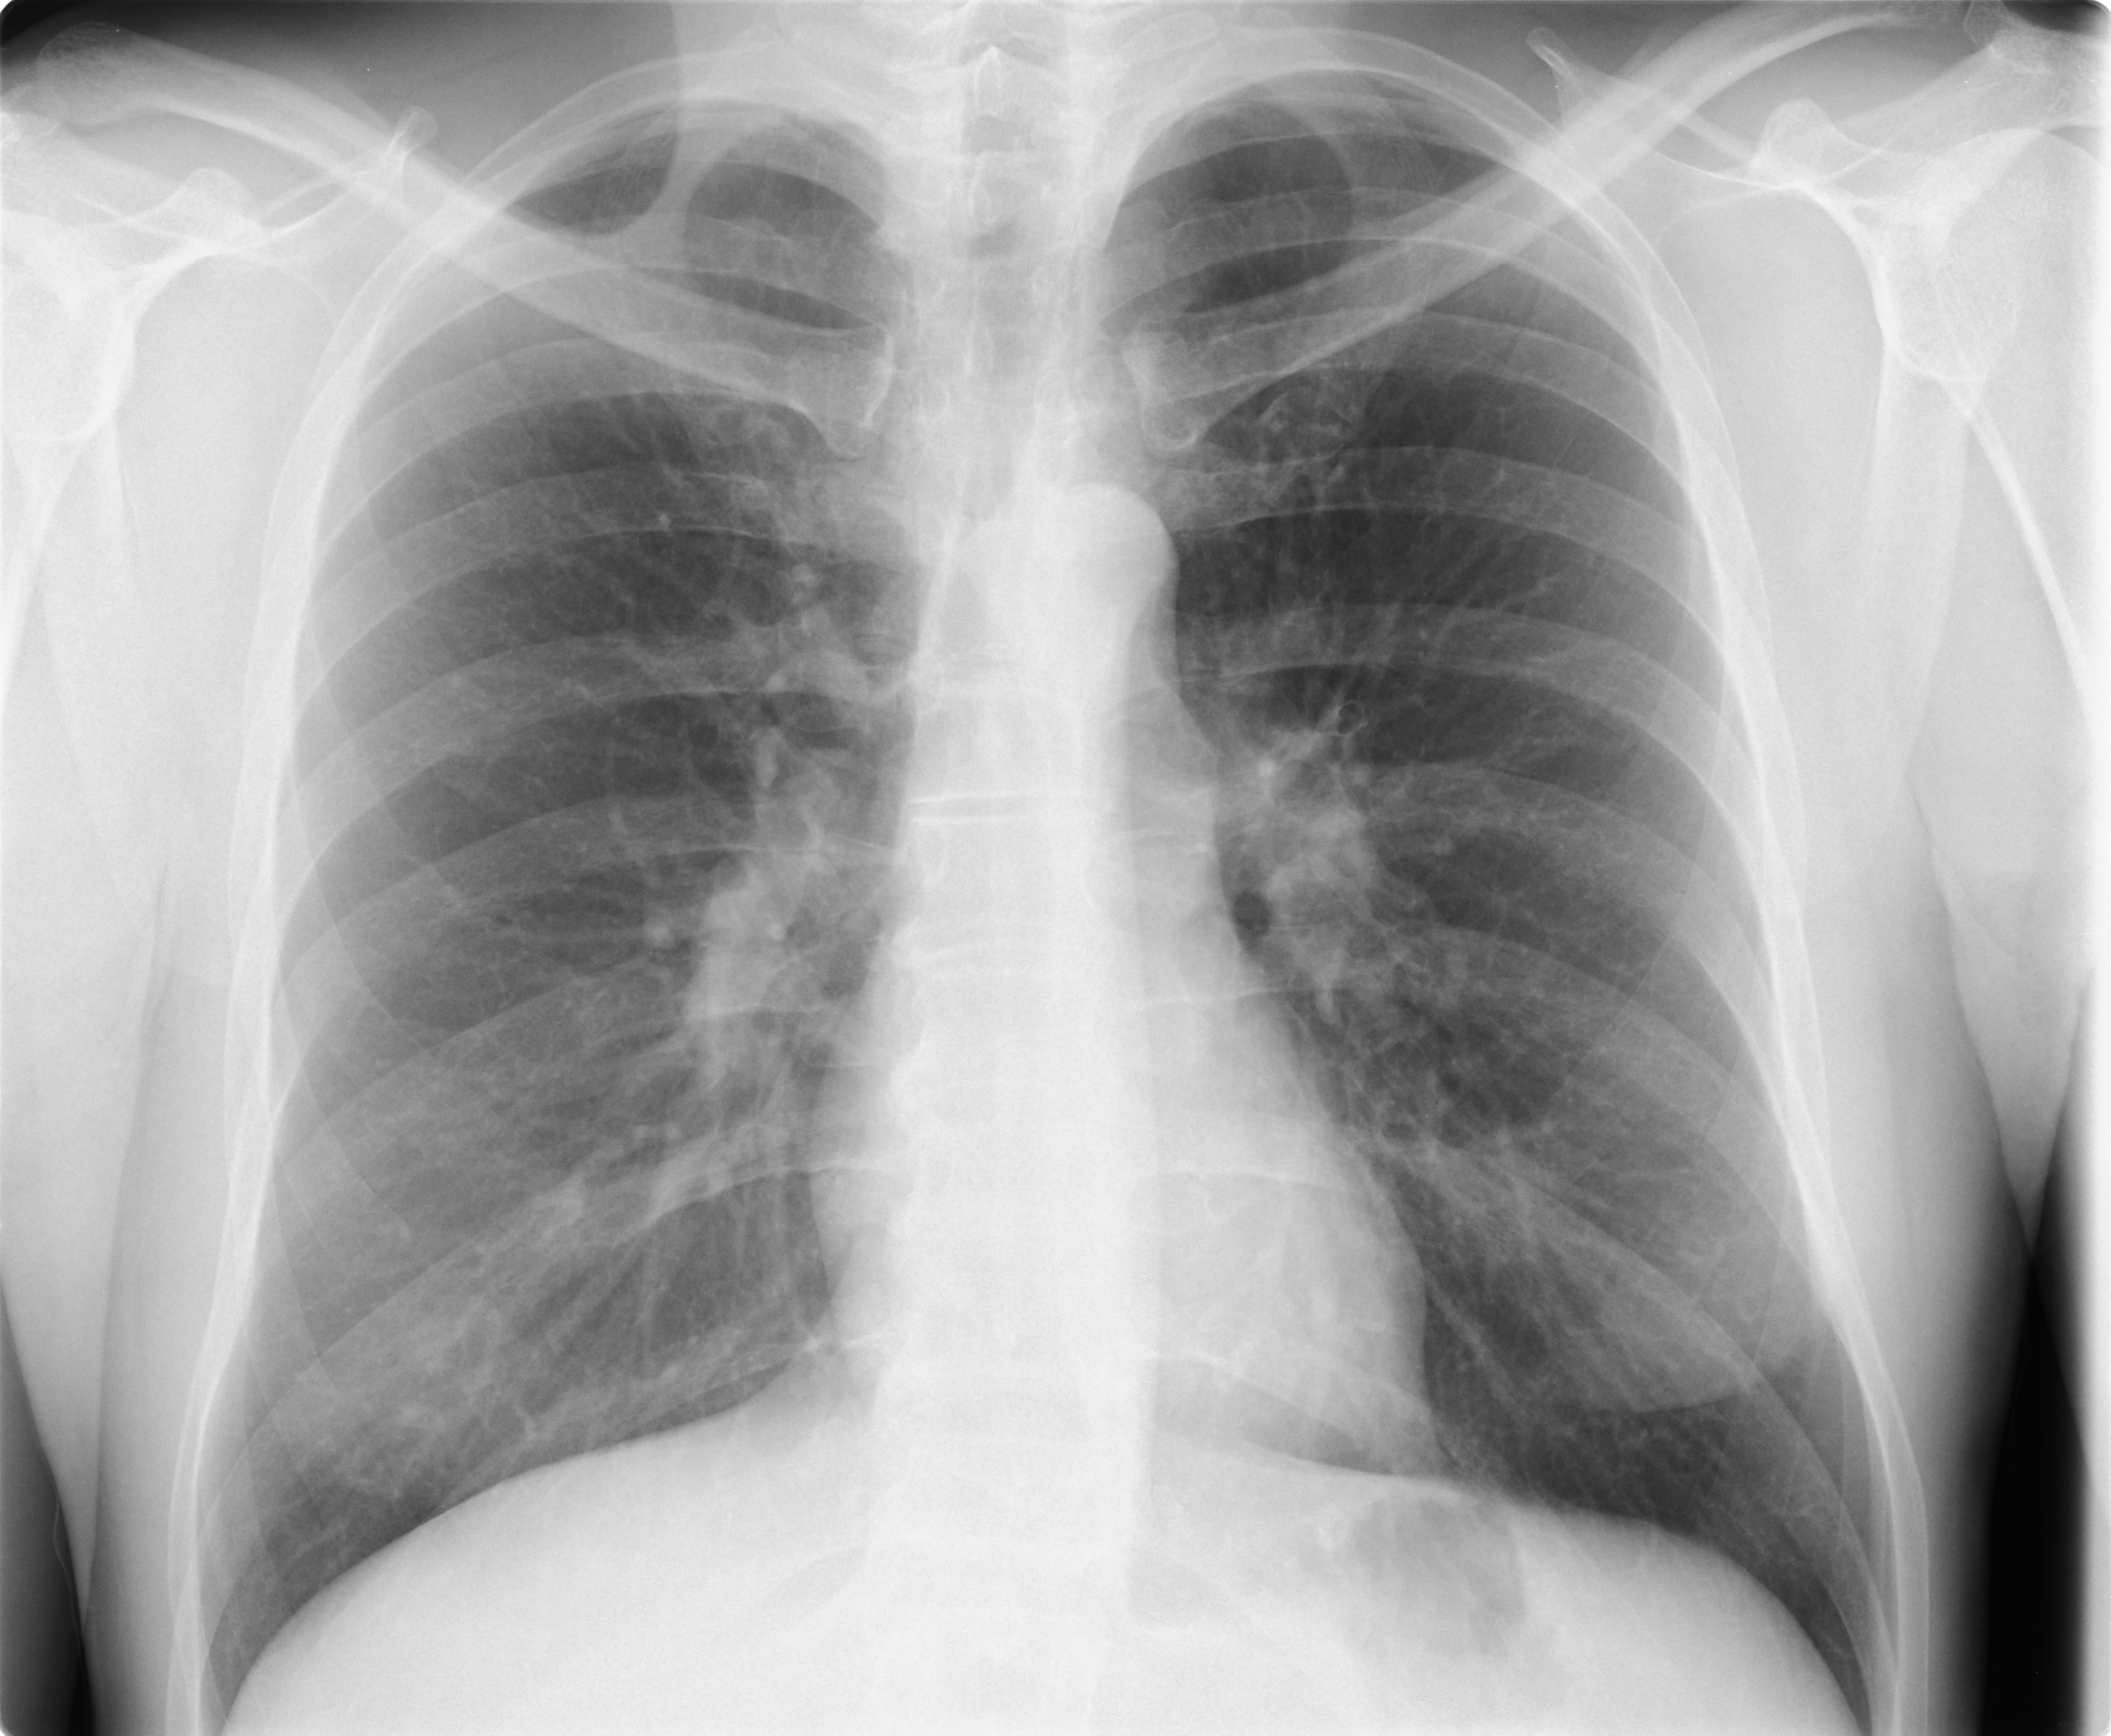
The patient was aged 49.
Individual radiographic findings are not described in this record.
{"study": "chest X-ray", "patient_sex": "male", "sars_cov_2_swab": "positive (virus detected)", "radiologist_label": "abnormal (finding recorded)"}